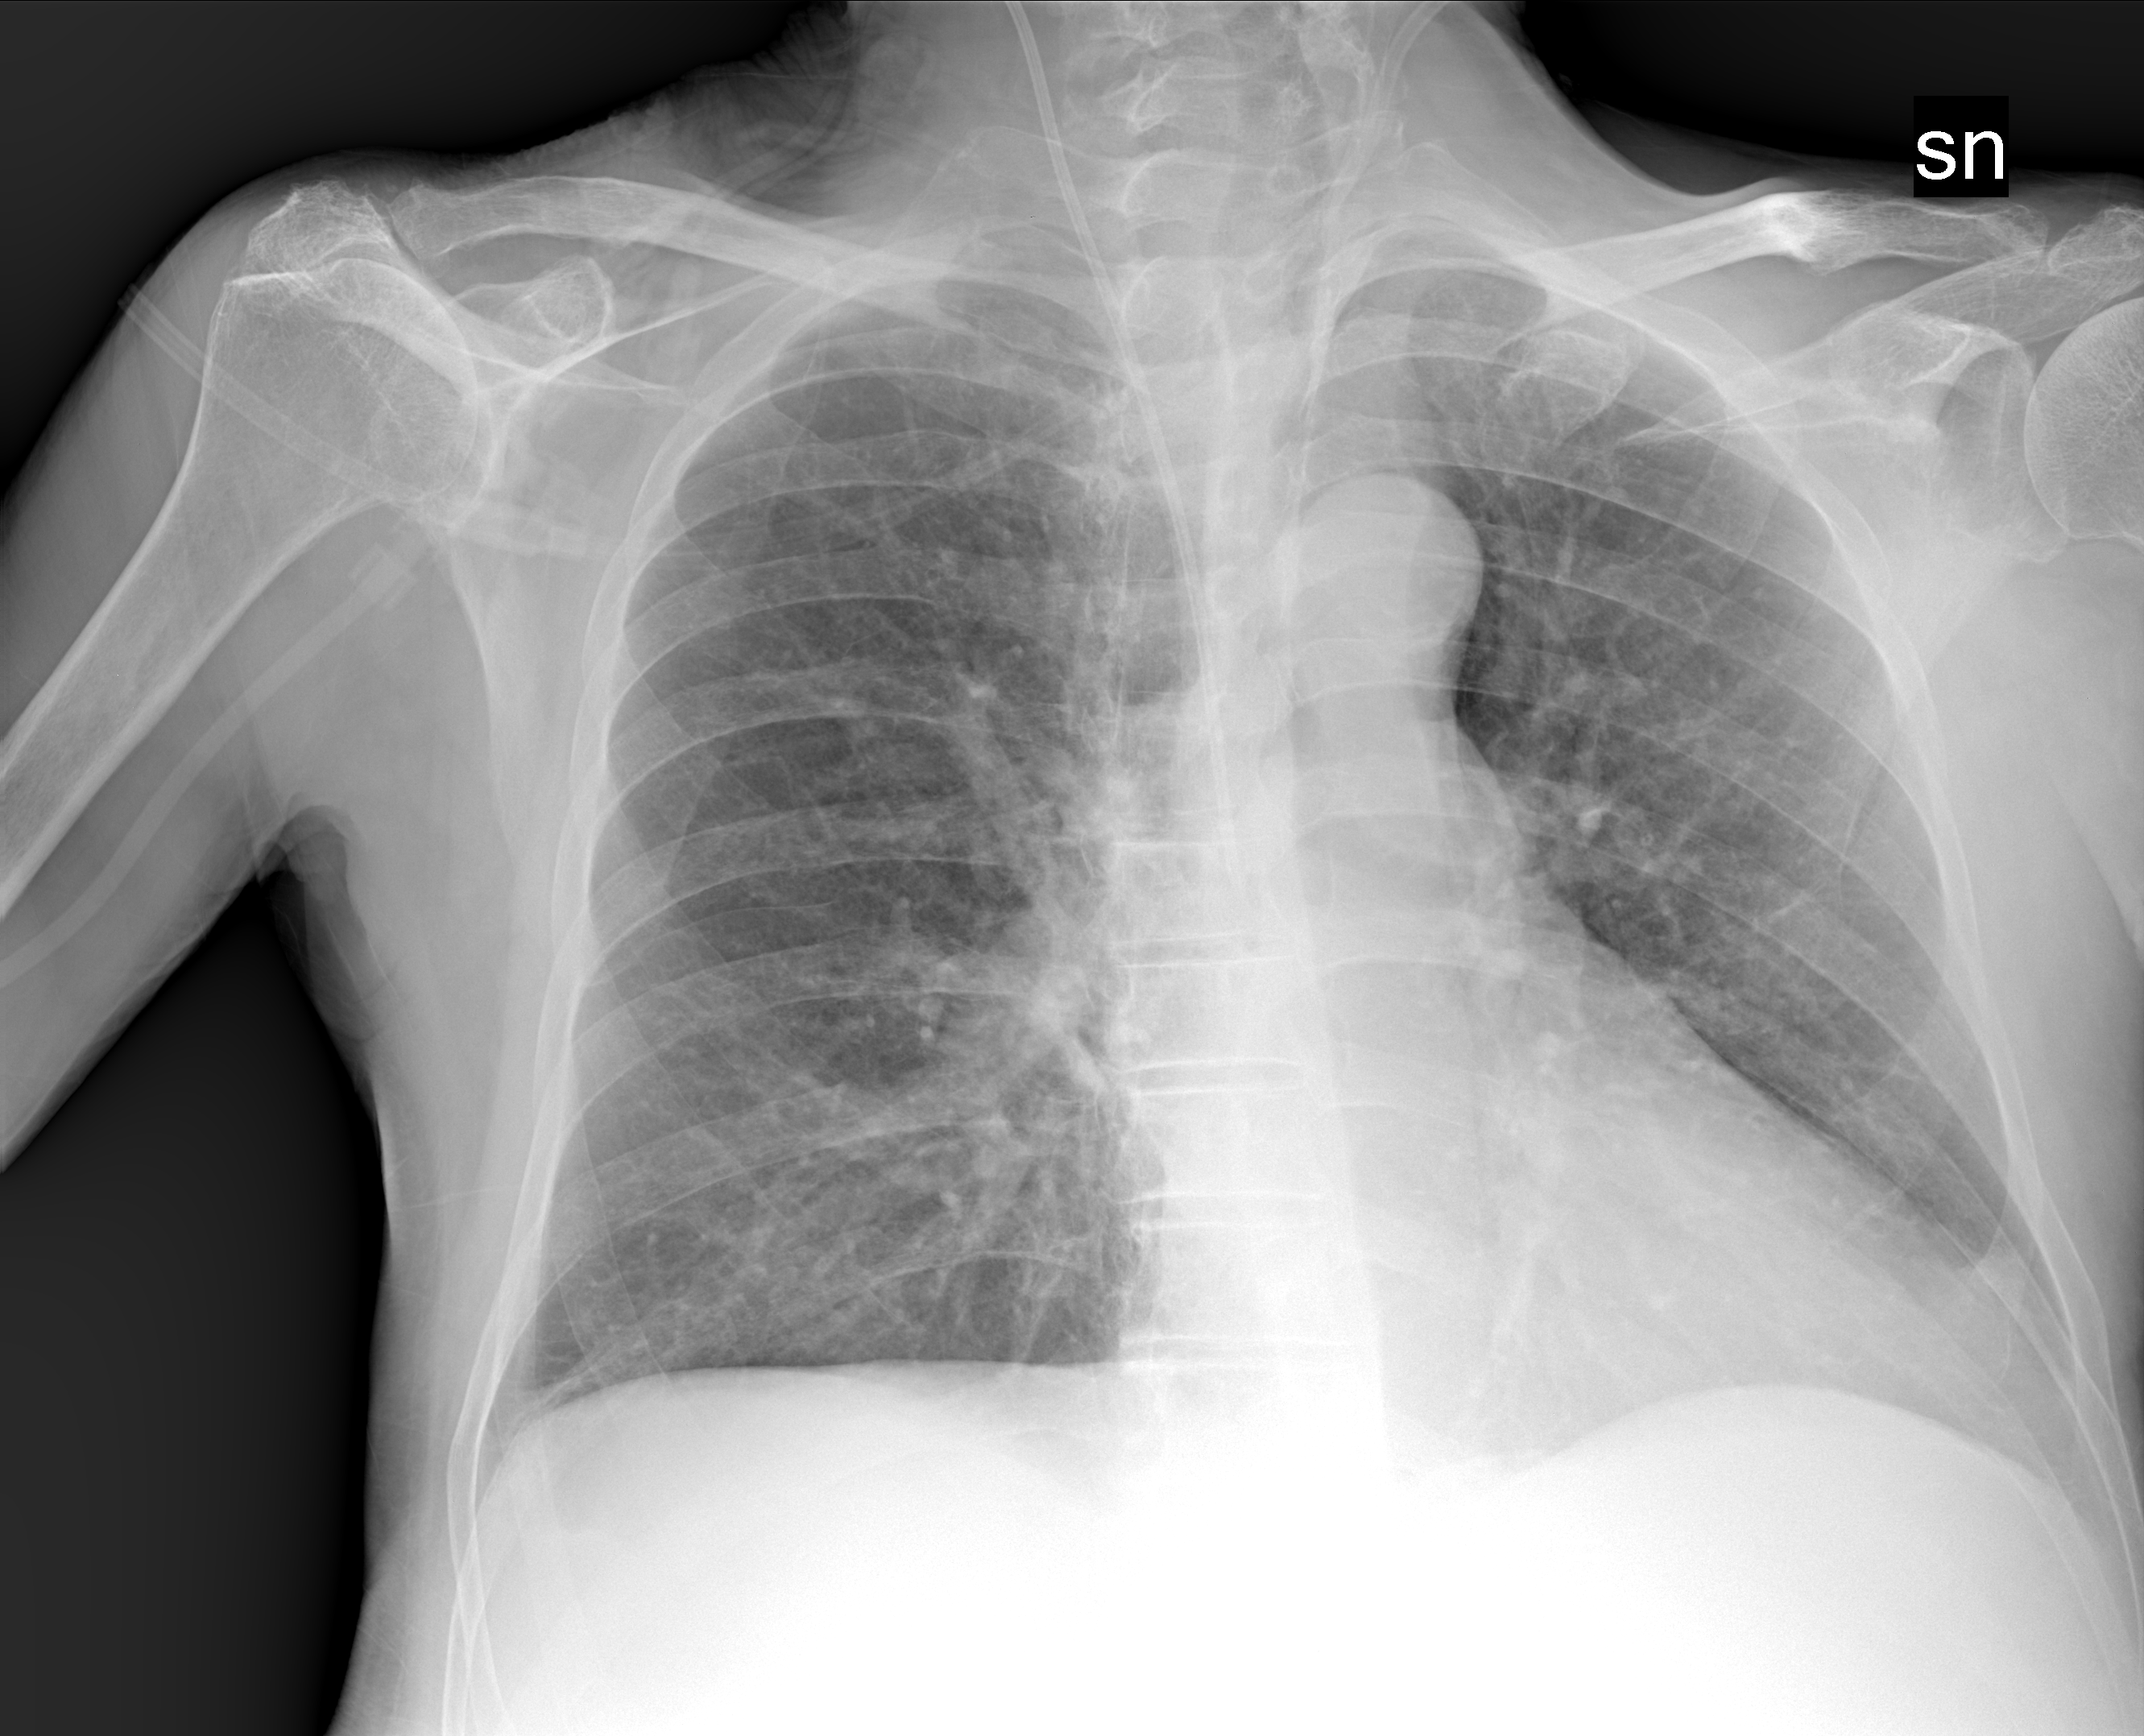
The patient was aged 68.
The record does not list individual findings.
Chest radiograph.
A nasopharyngeal swab confirmed SARS-CoV-2 infection in this patient.
Radiologists recorded no apparent lung abnormality.